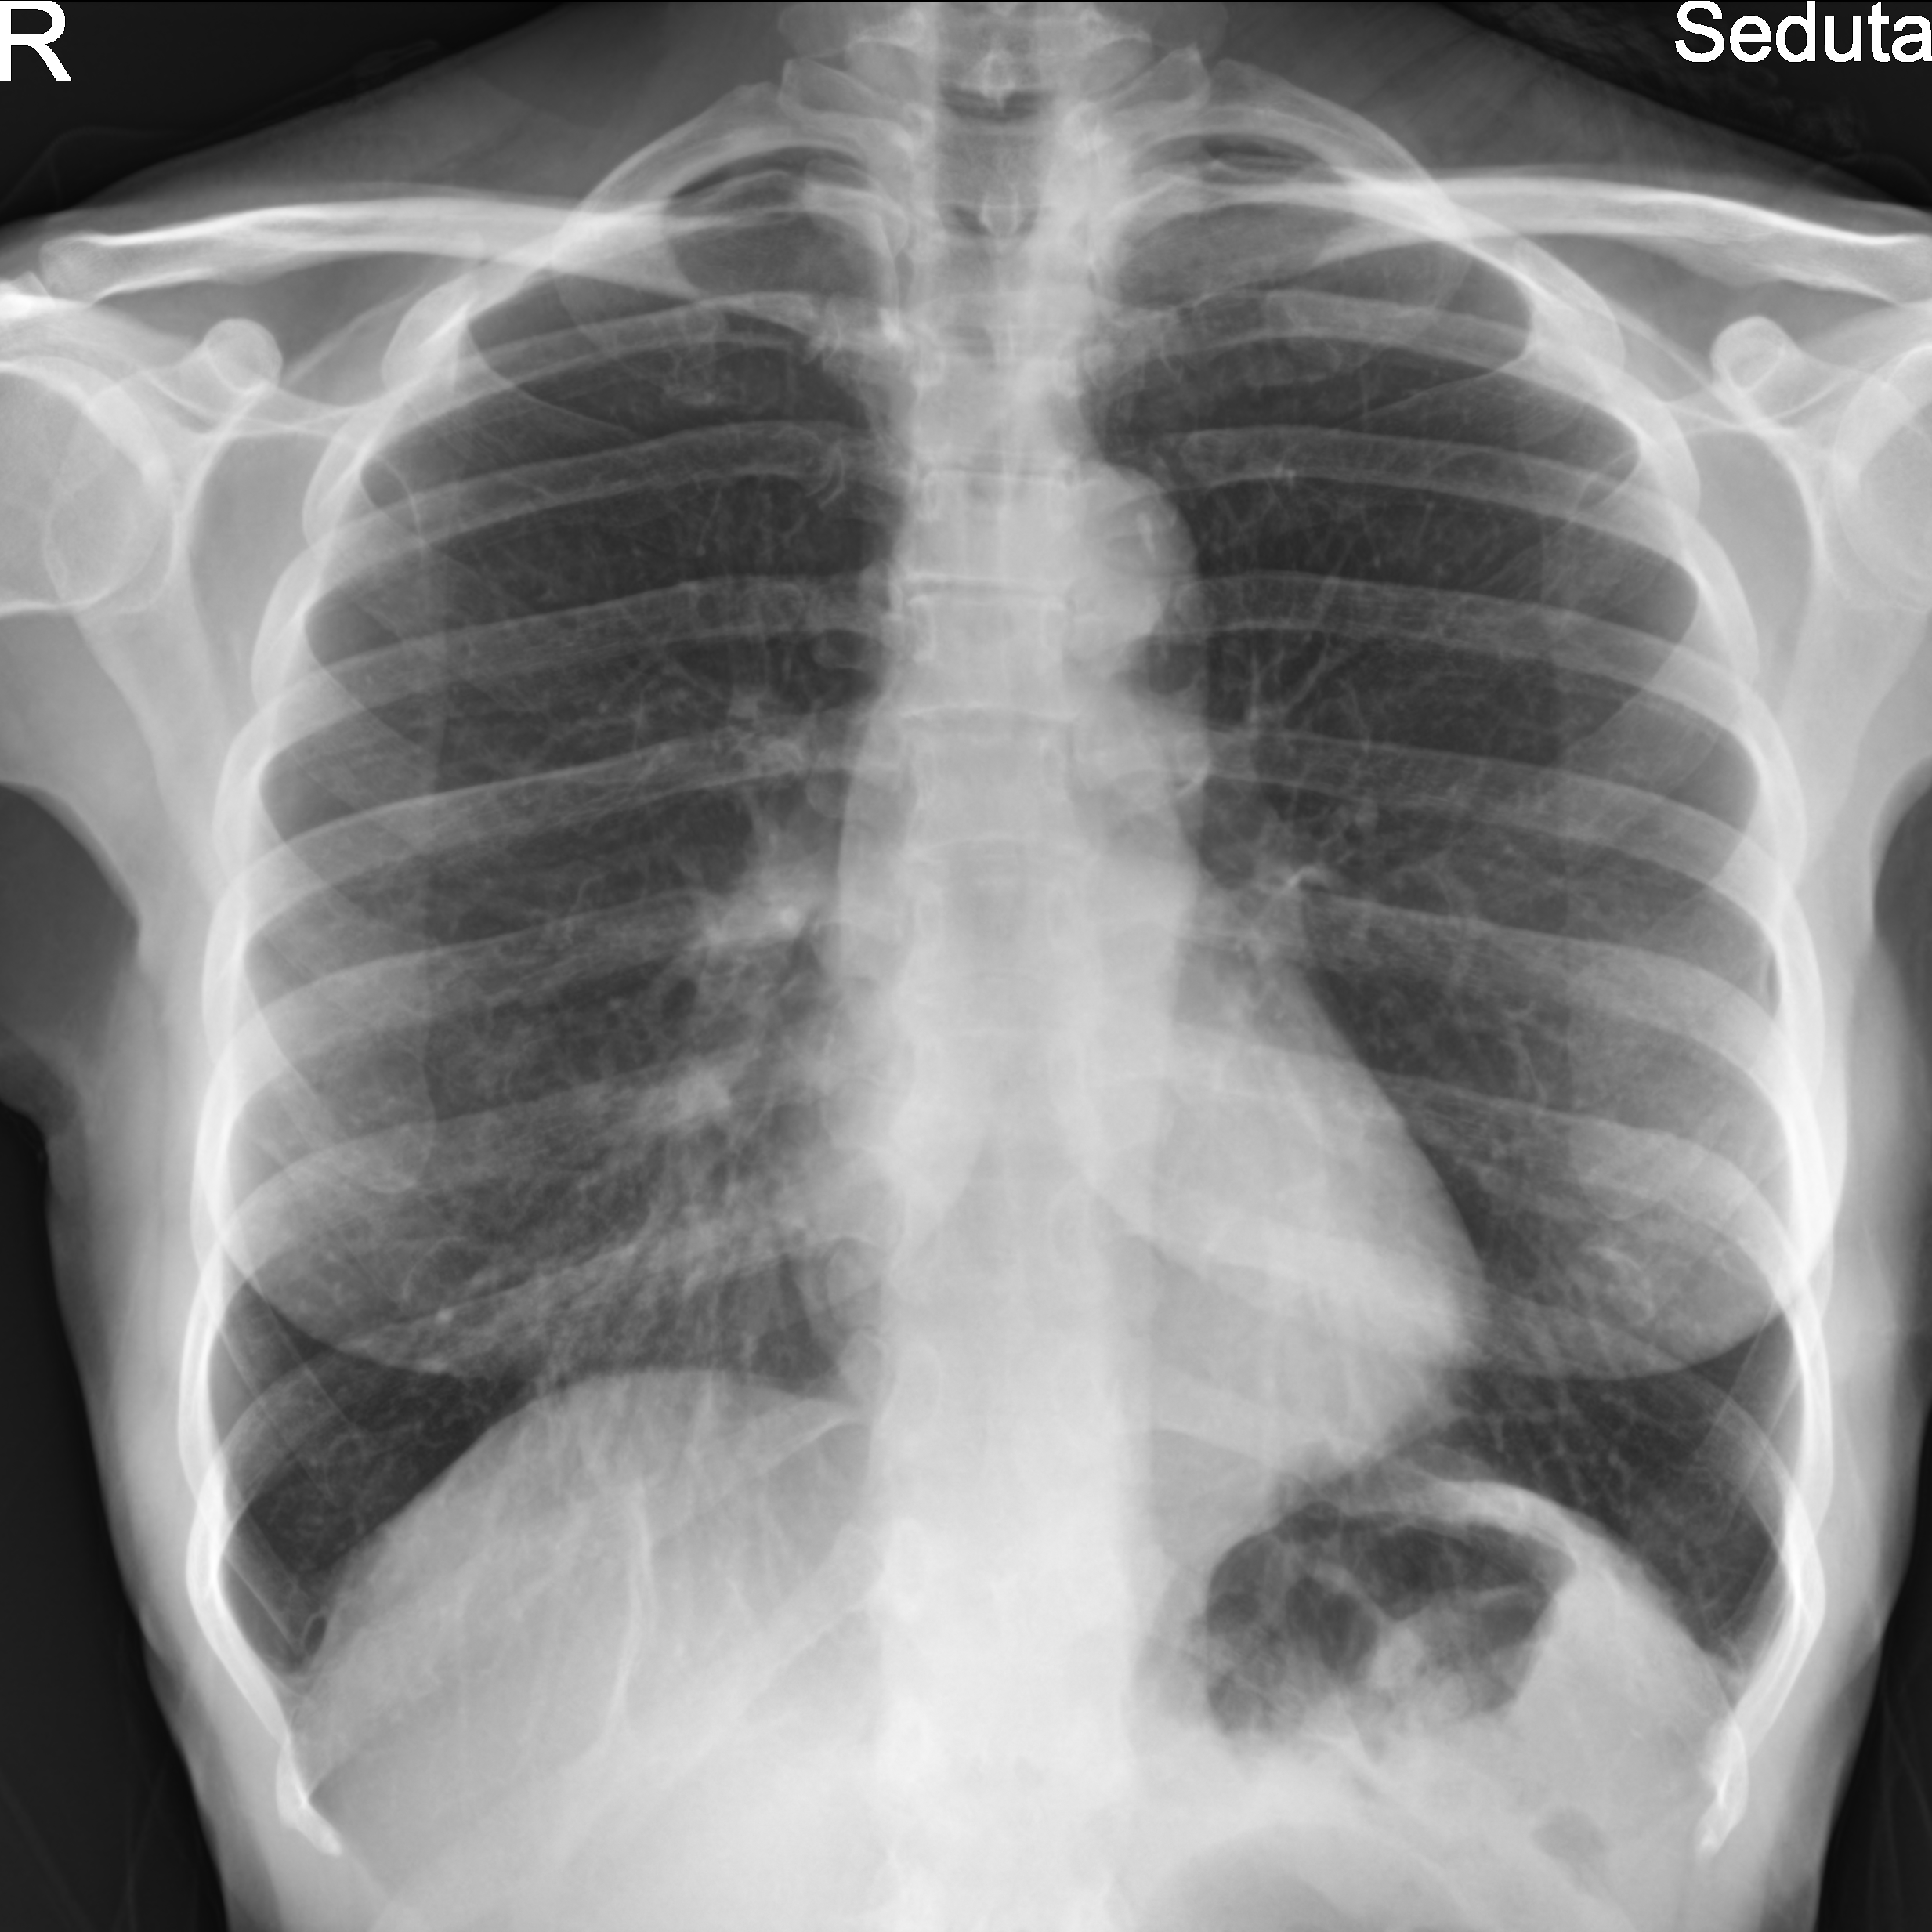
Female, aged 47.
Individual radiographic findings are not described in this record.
Plain film of the chest, AP (anteroposterior) view.
Laboratory testing of a nasopharyngeal swab was positive for SARS-CoV-2.